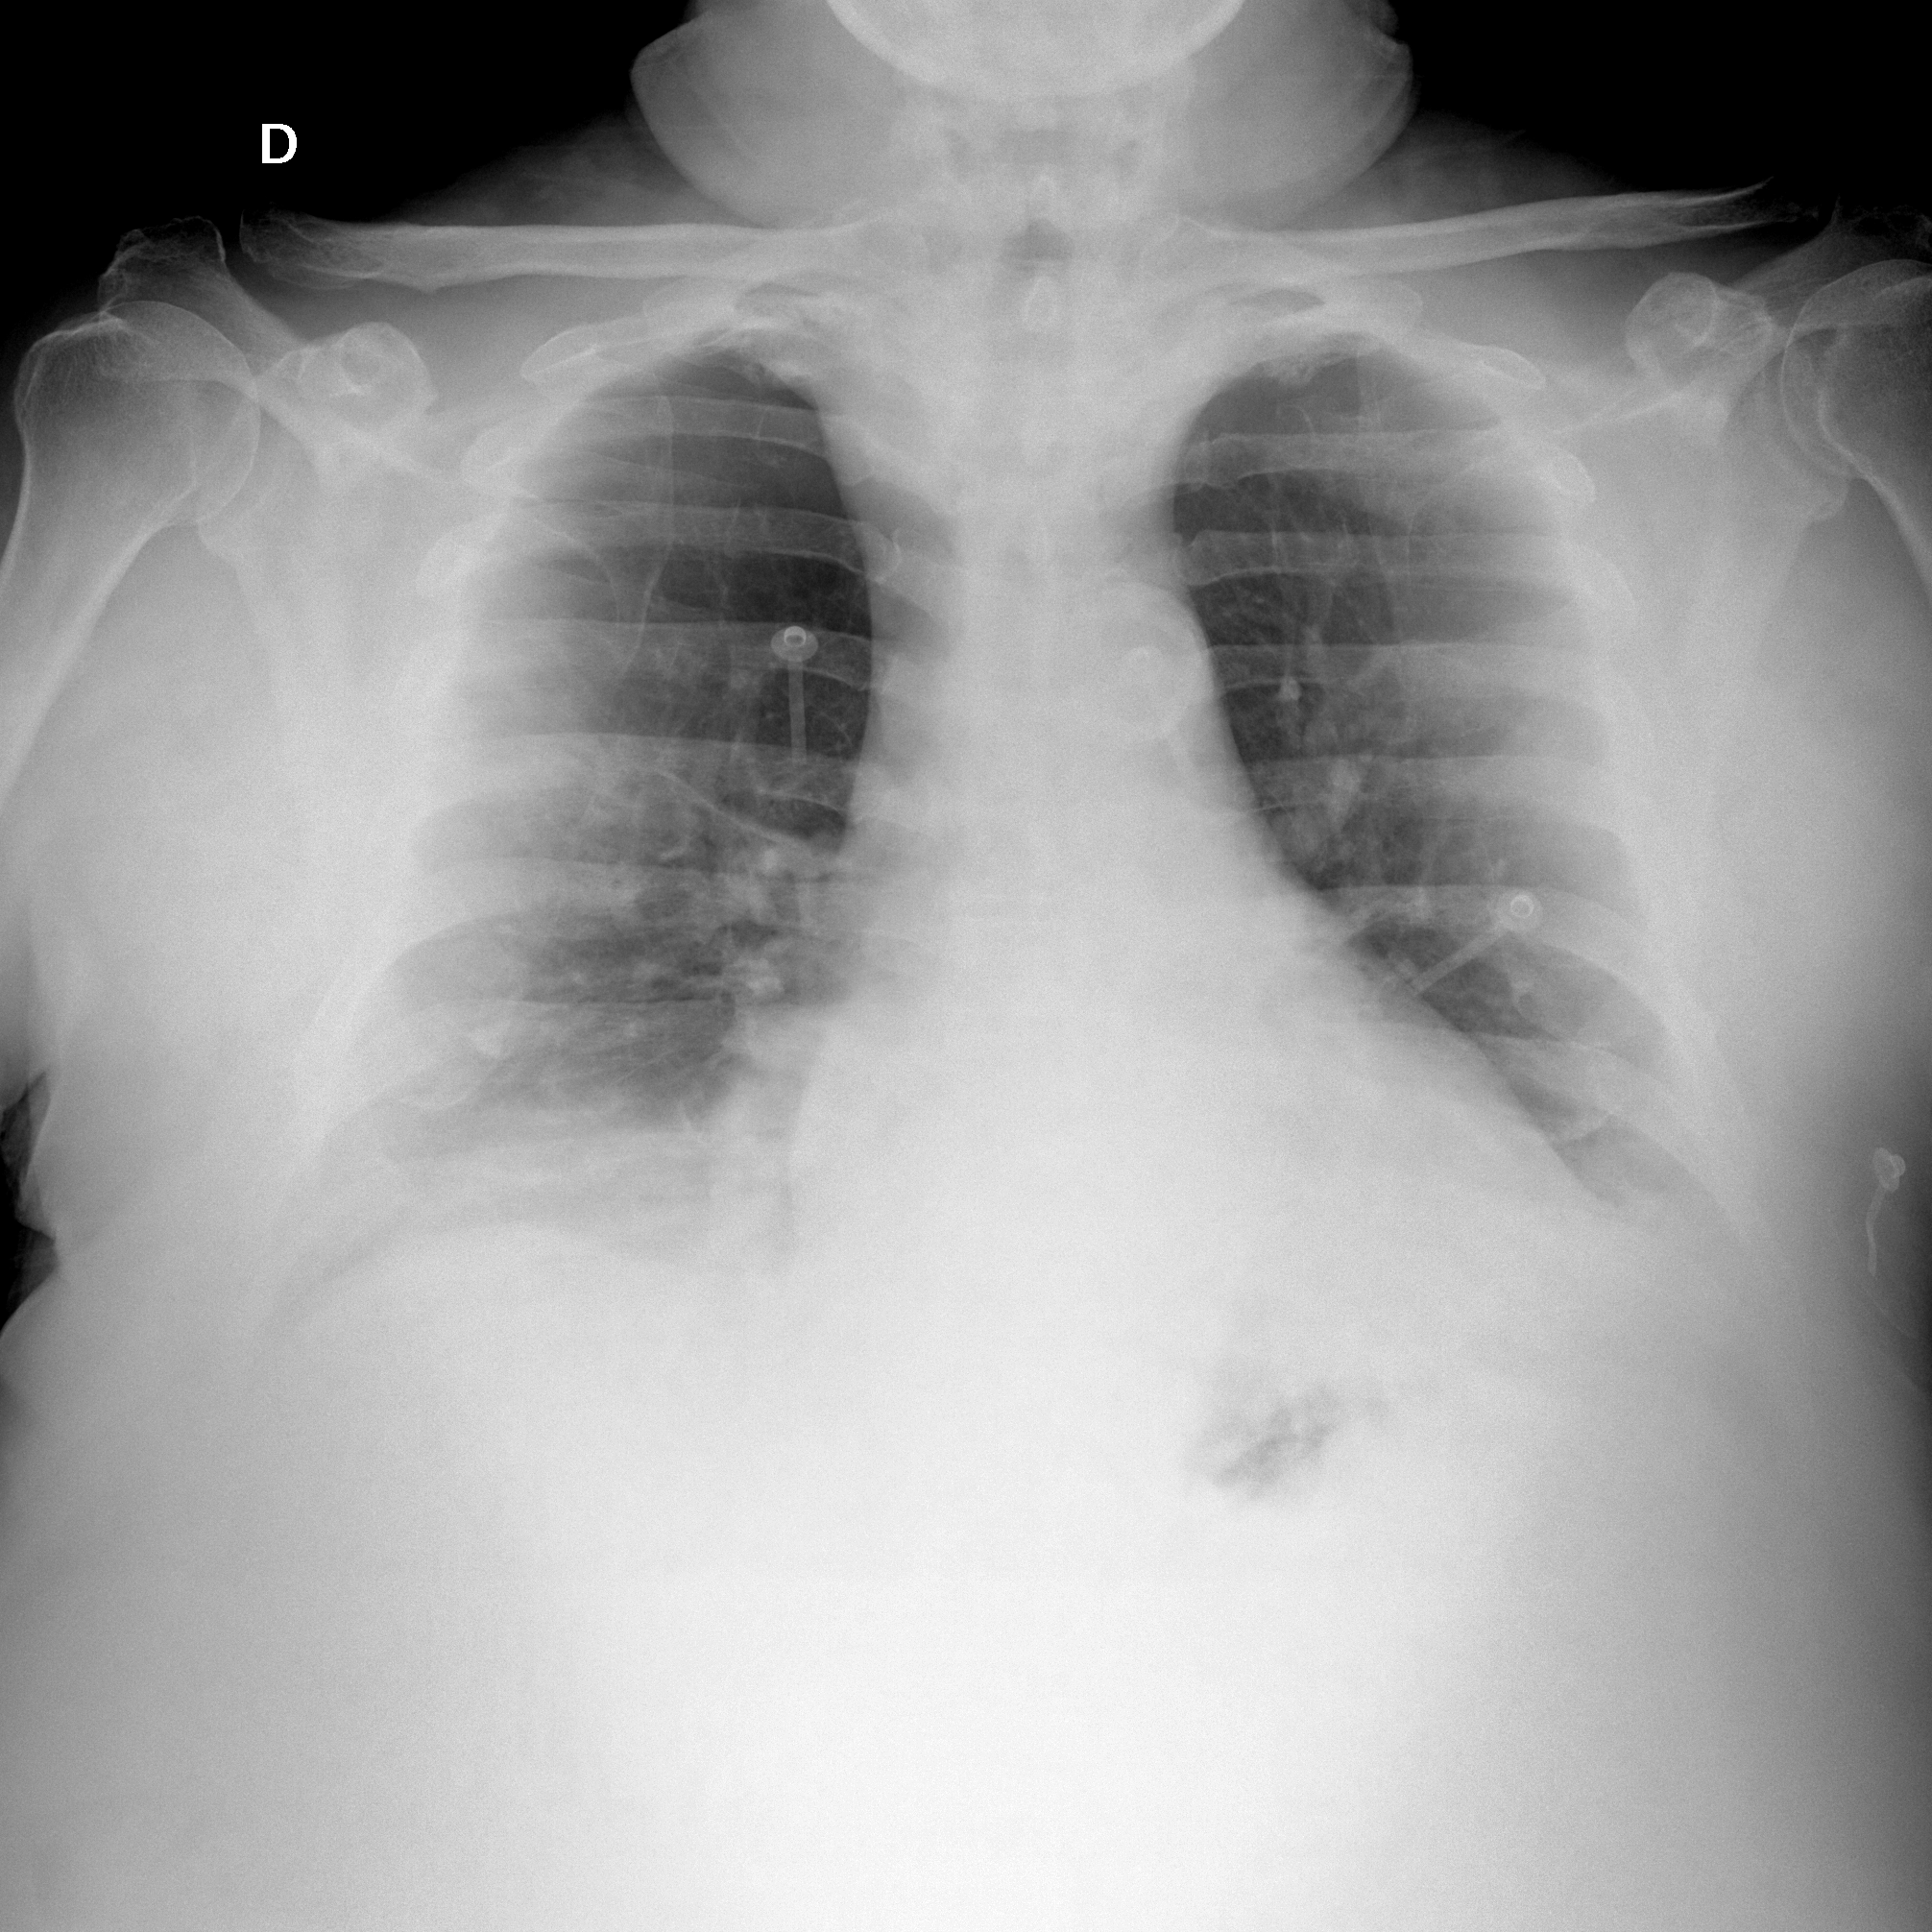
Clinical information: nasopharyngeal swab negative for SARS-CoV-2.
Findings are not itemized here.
Study: CXR
View: anteroposterior (AP)
Finding label: radiological finding recorded